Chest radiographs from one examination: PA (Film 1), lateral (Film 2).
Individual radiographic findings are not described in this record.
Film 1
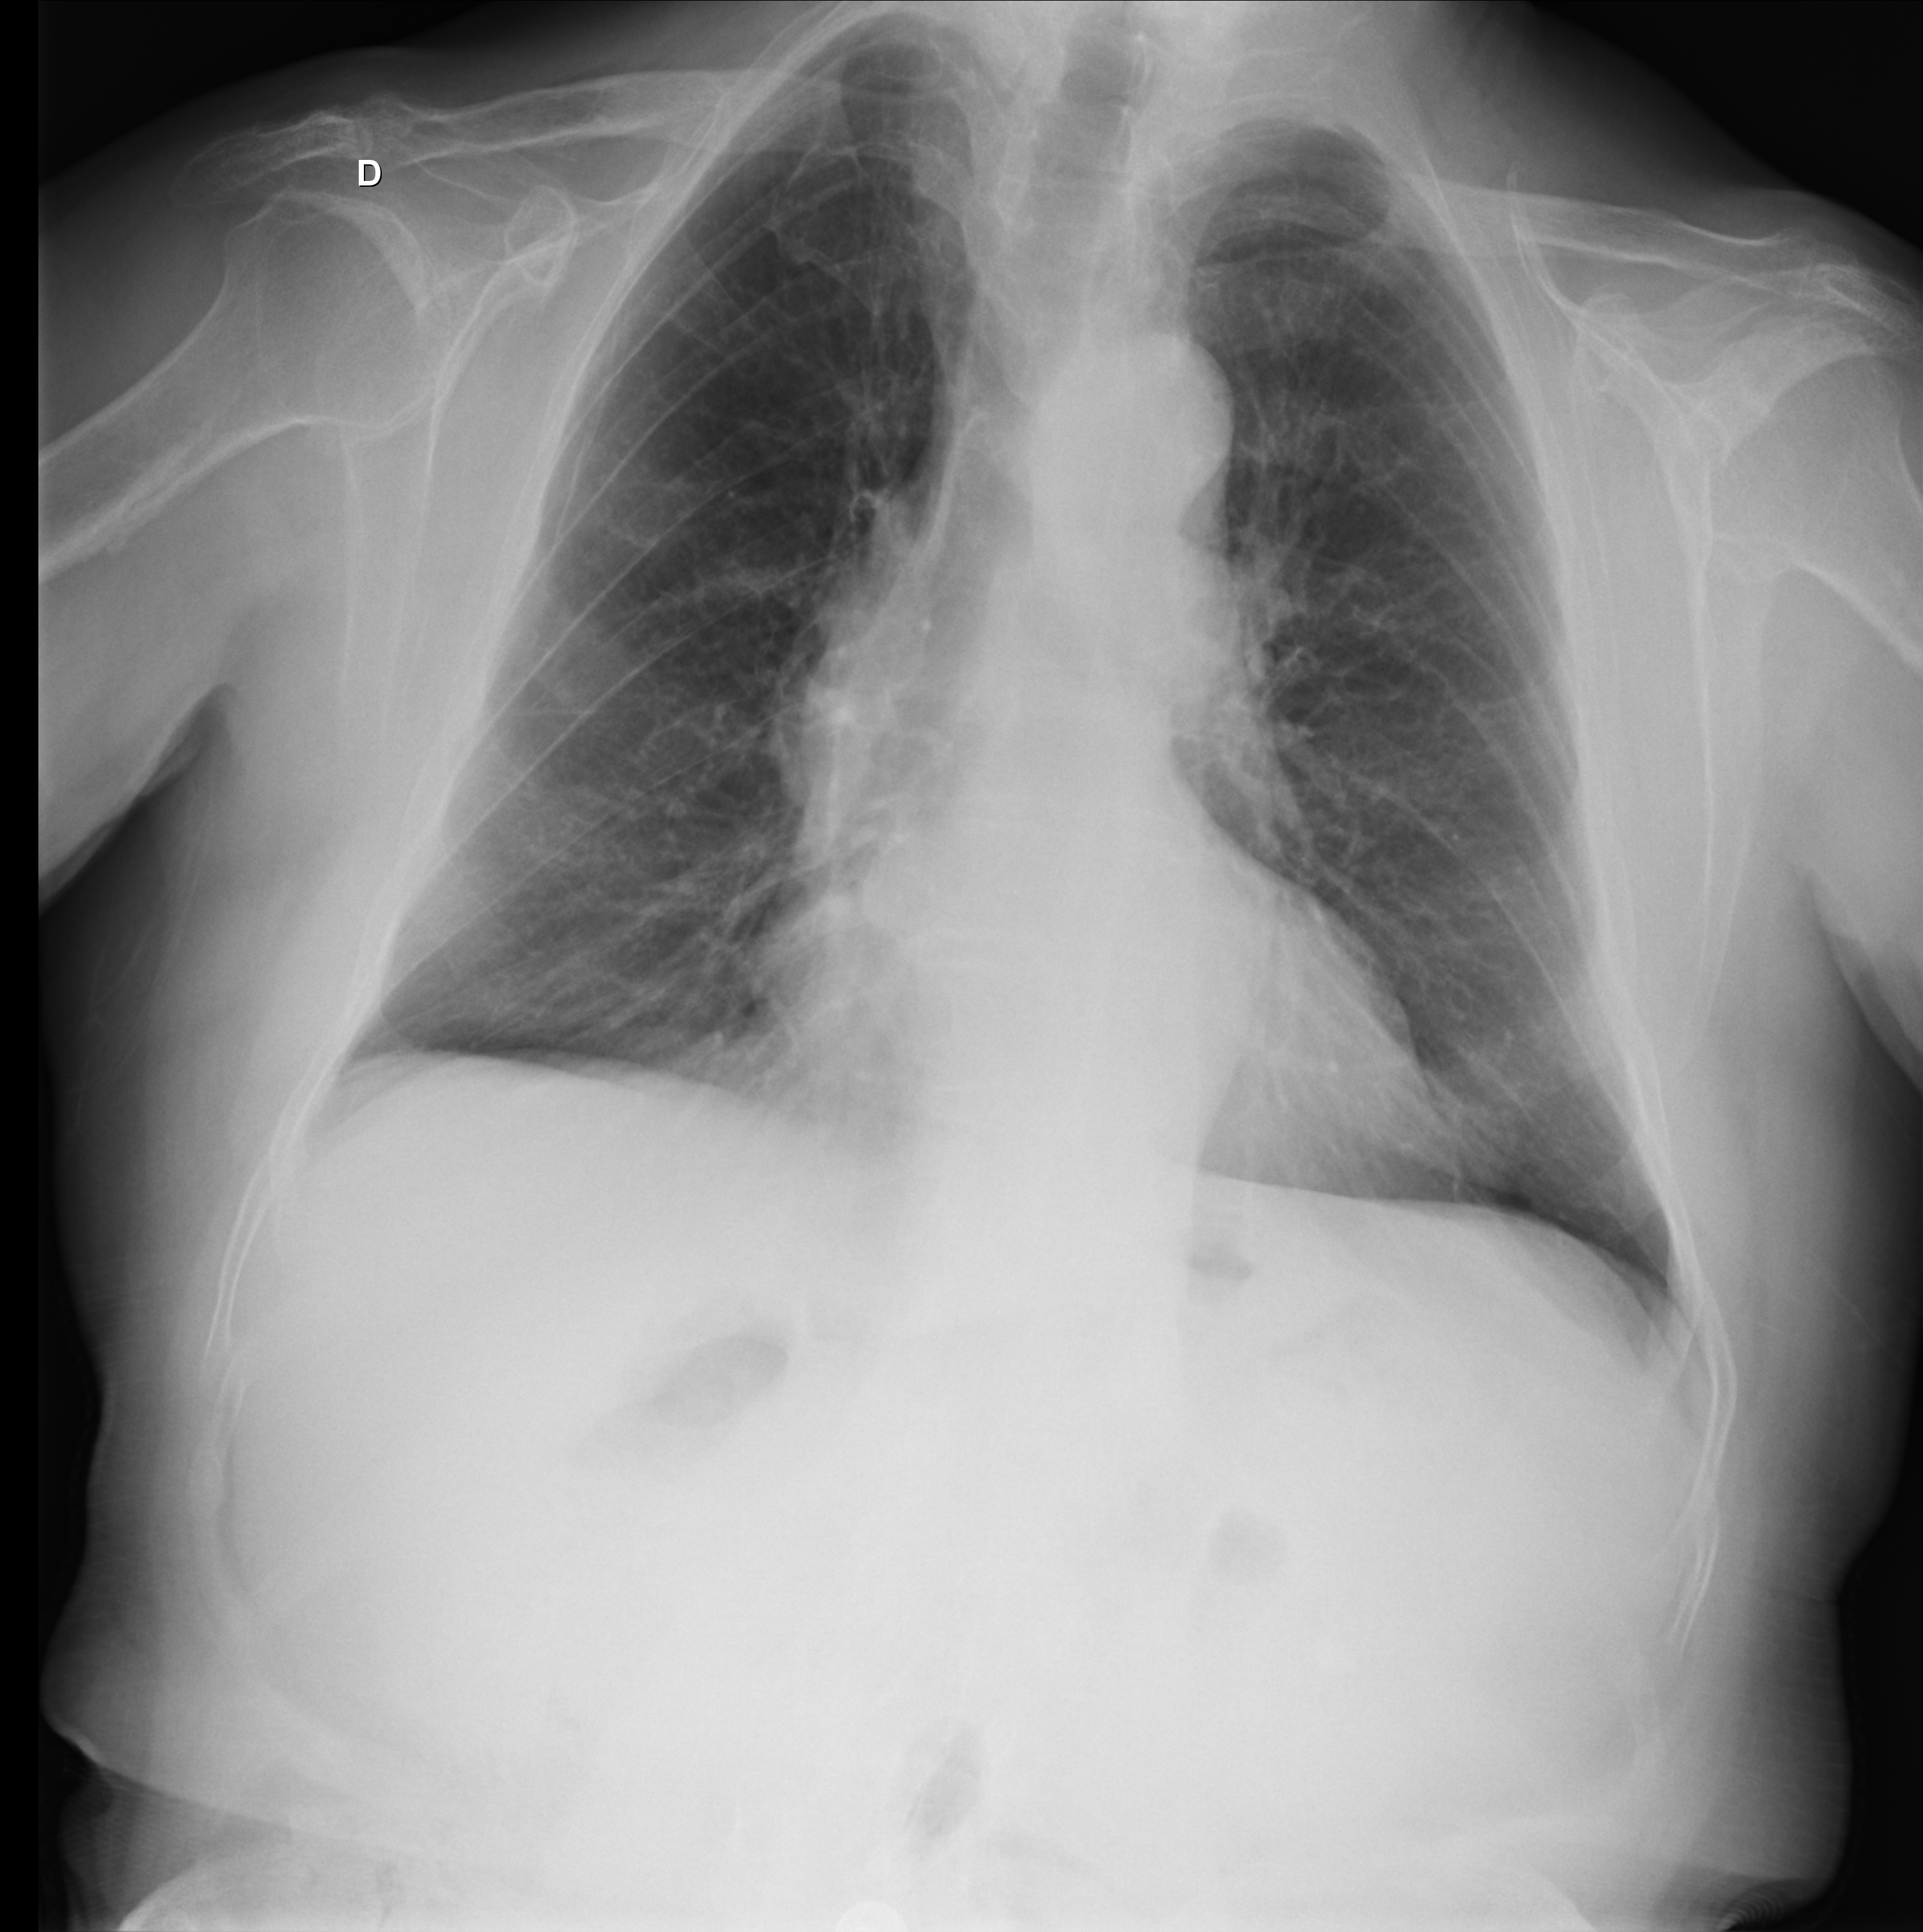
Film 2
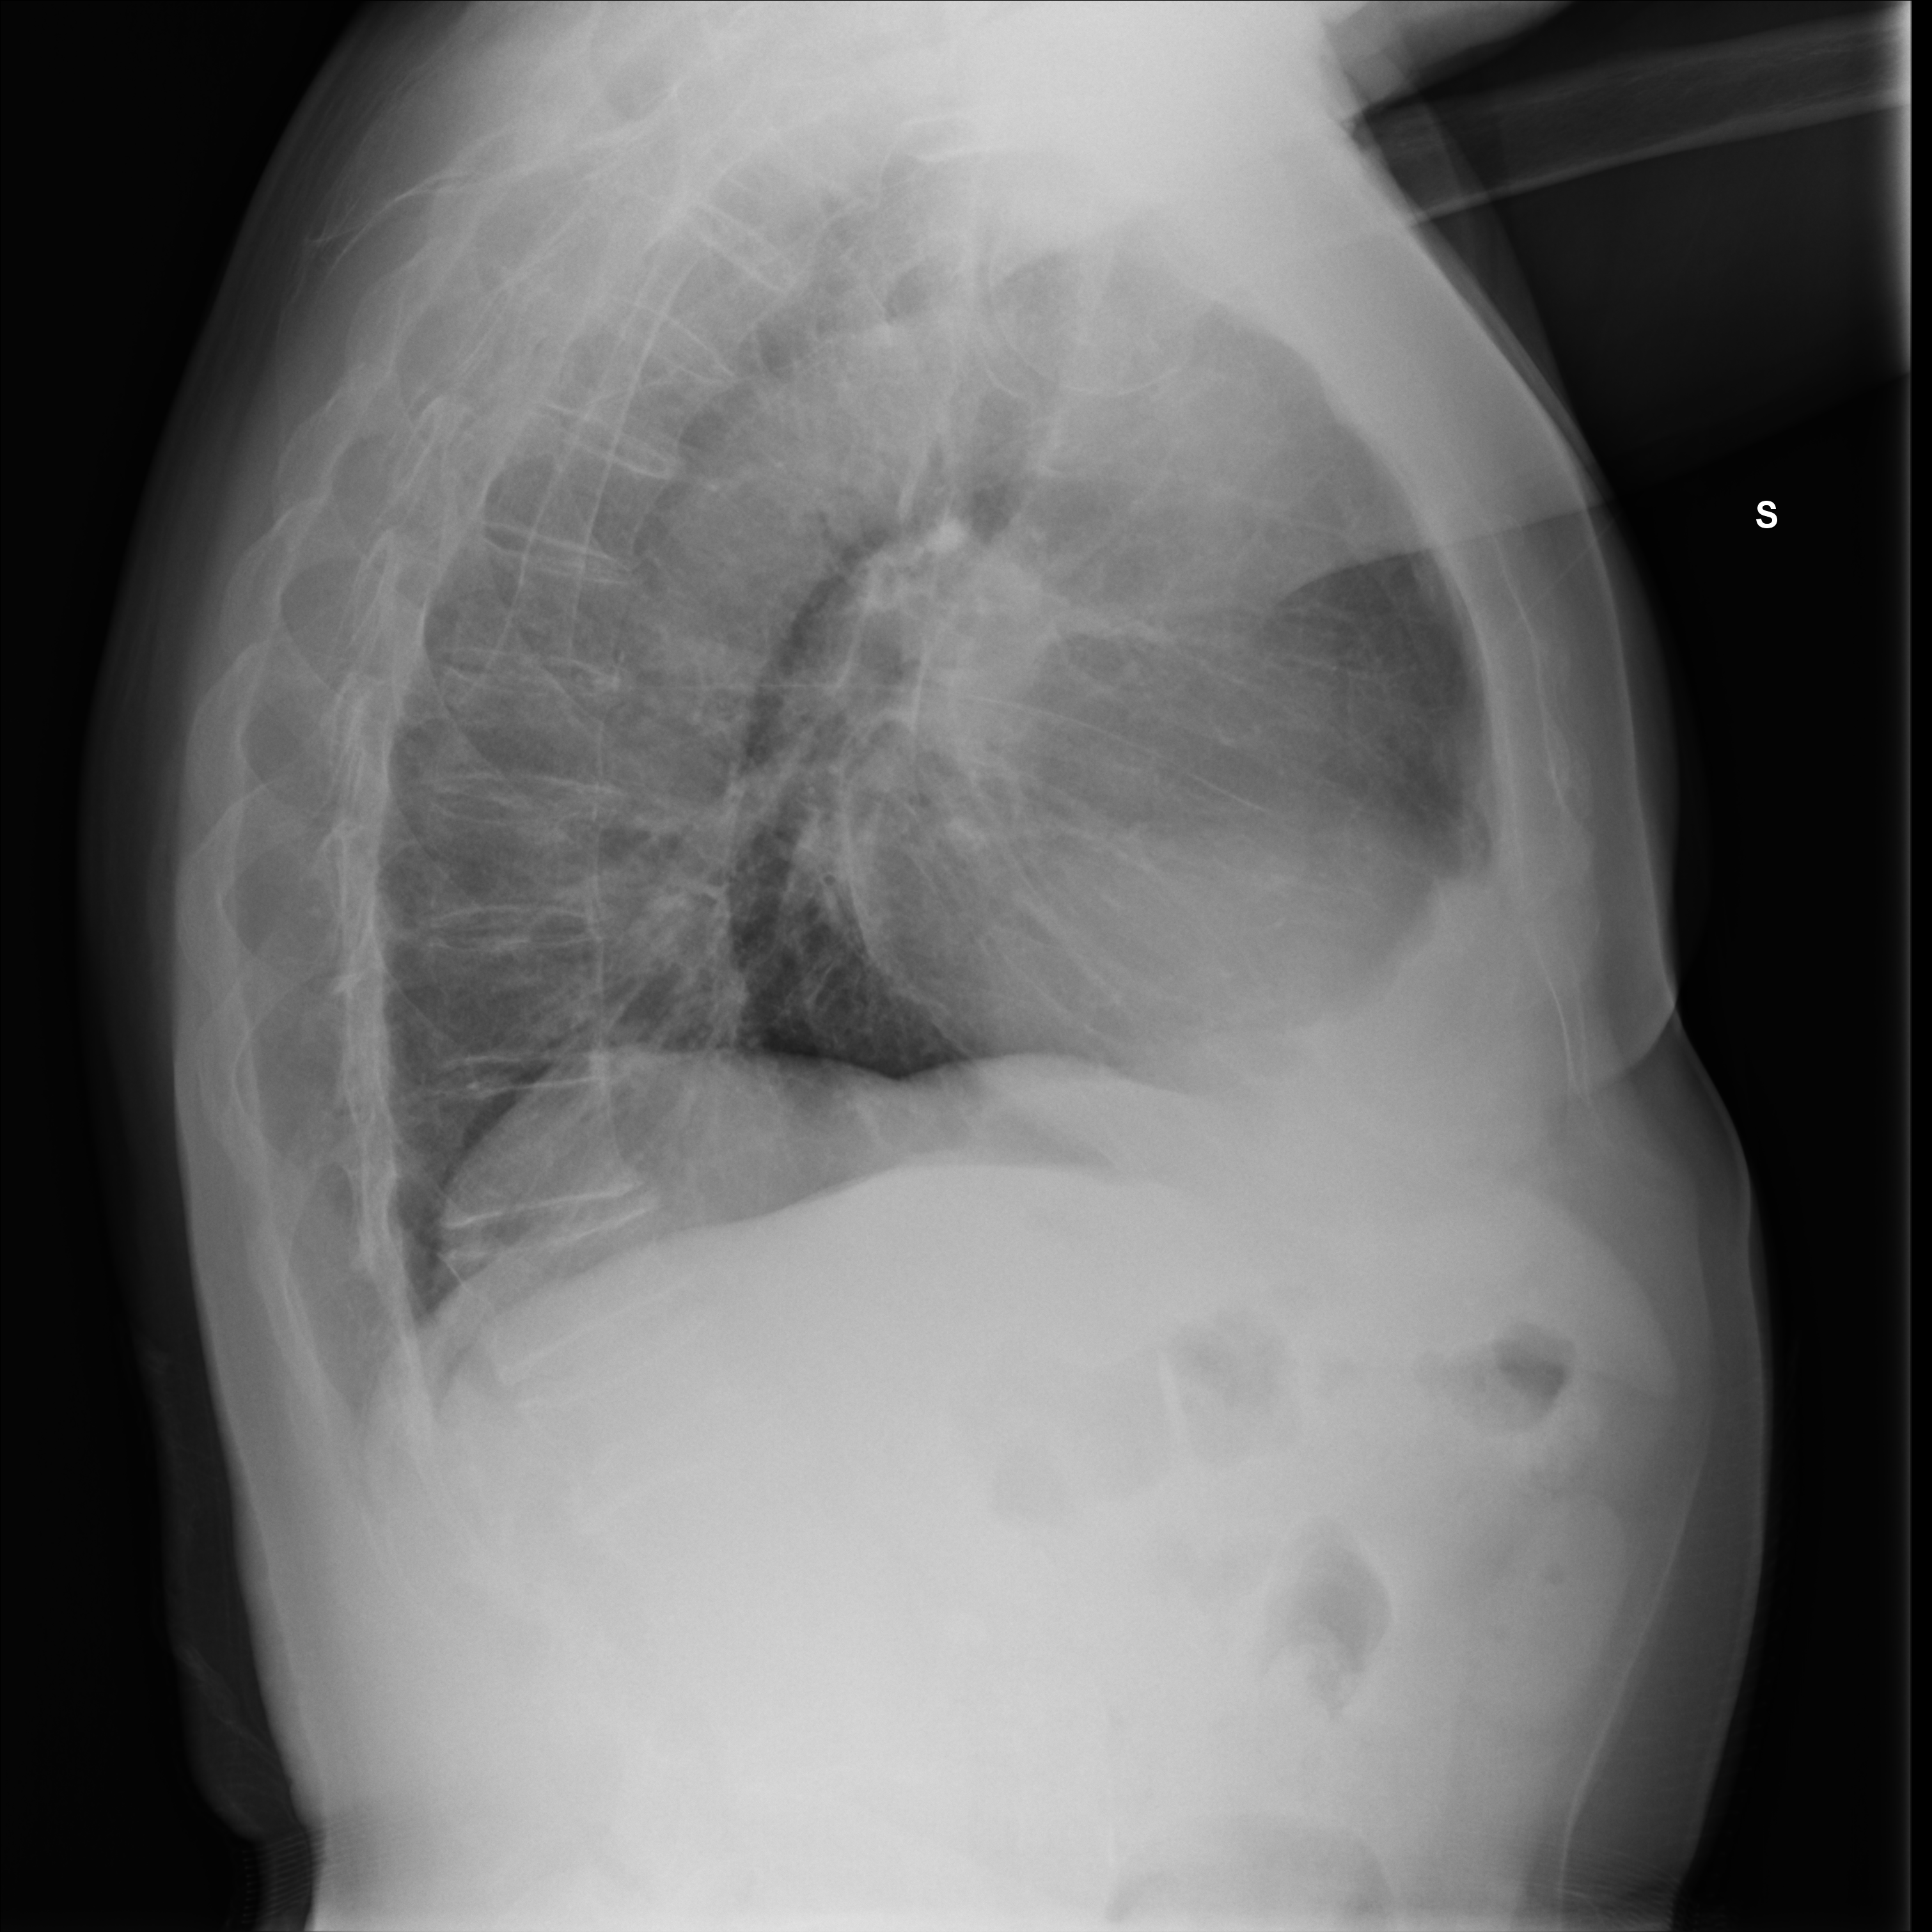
COVID-19 swab: negative (virus not detected)
Recorded assessment: no apparent lung abnormality